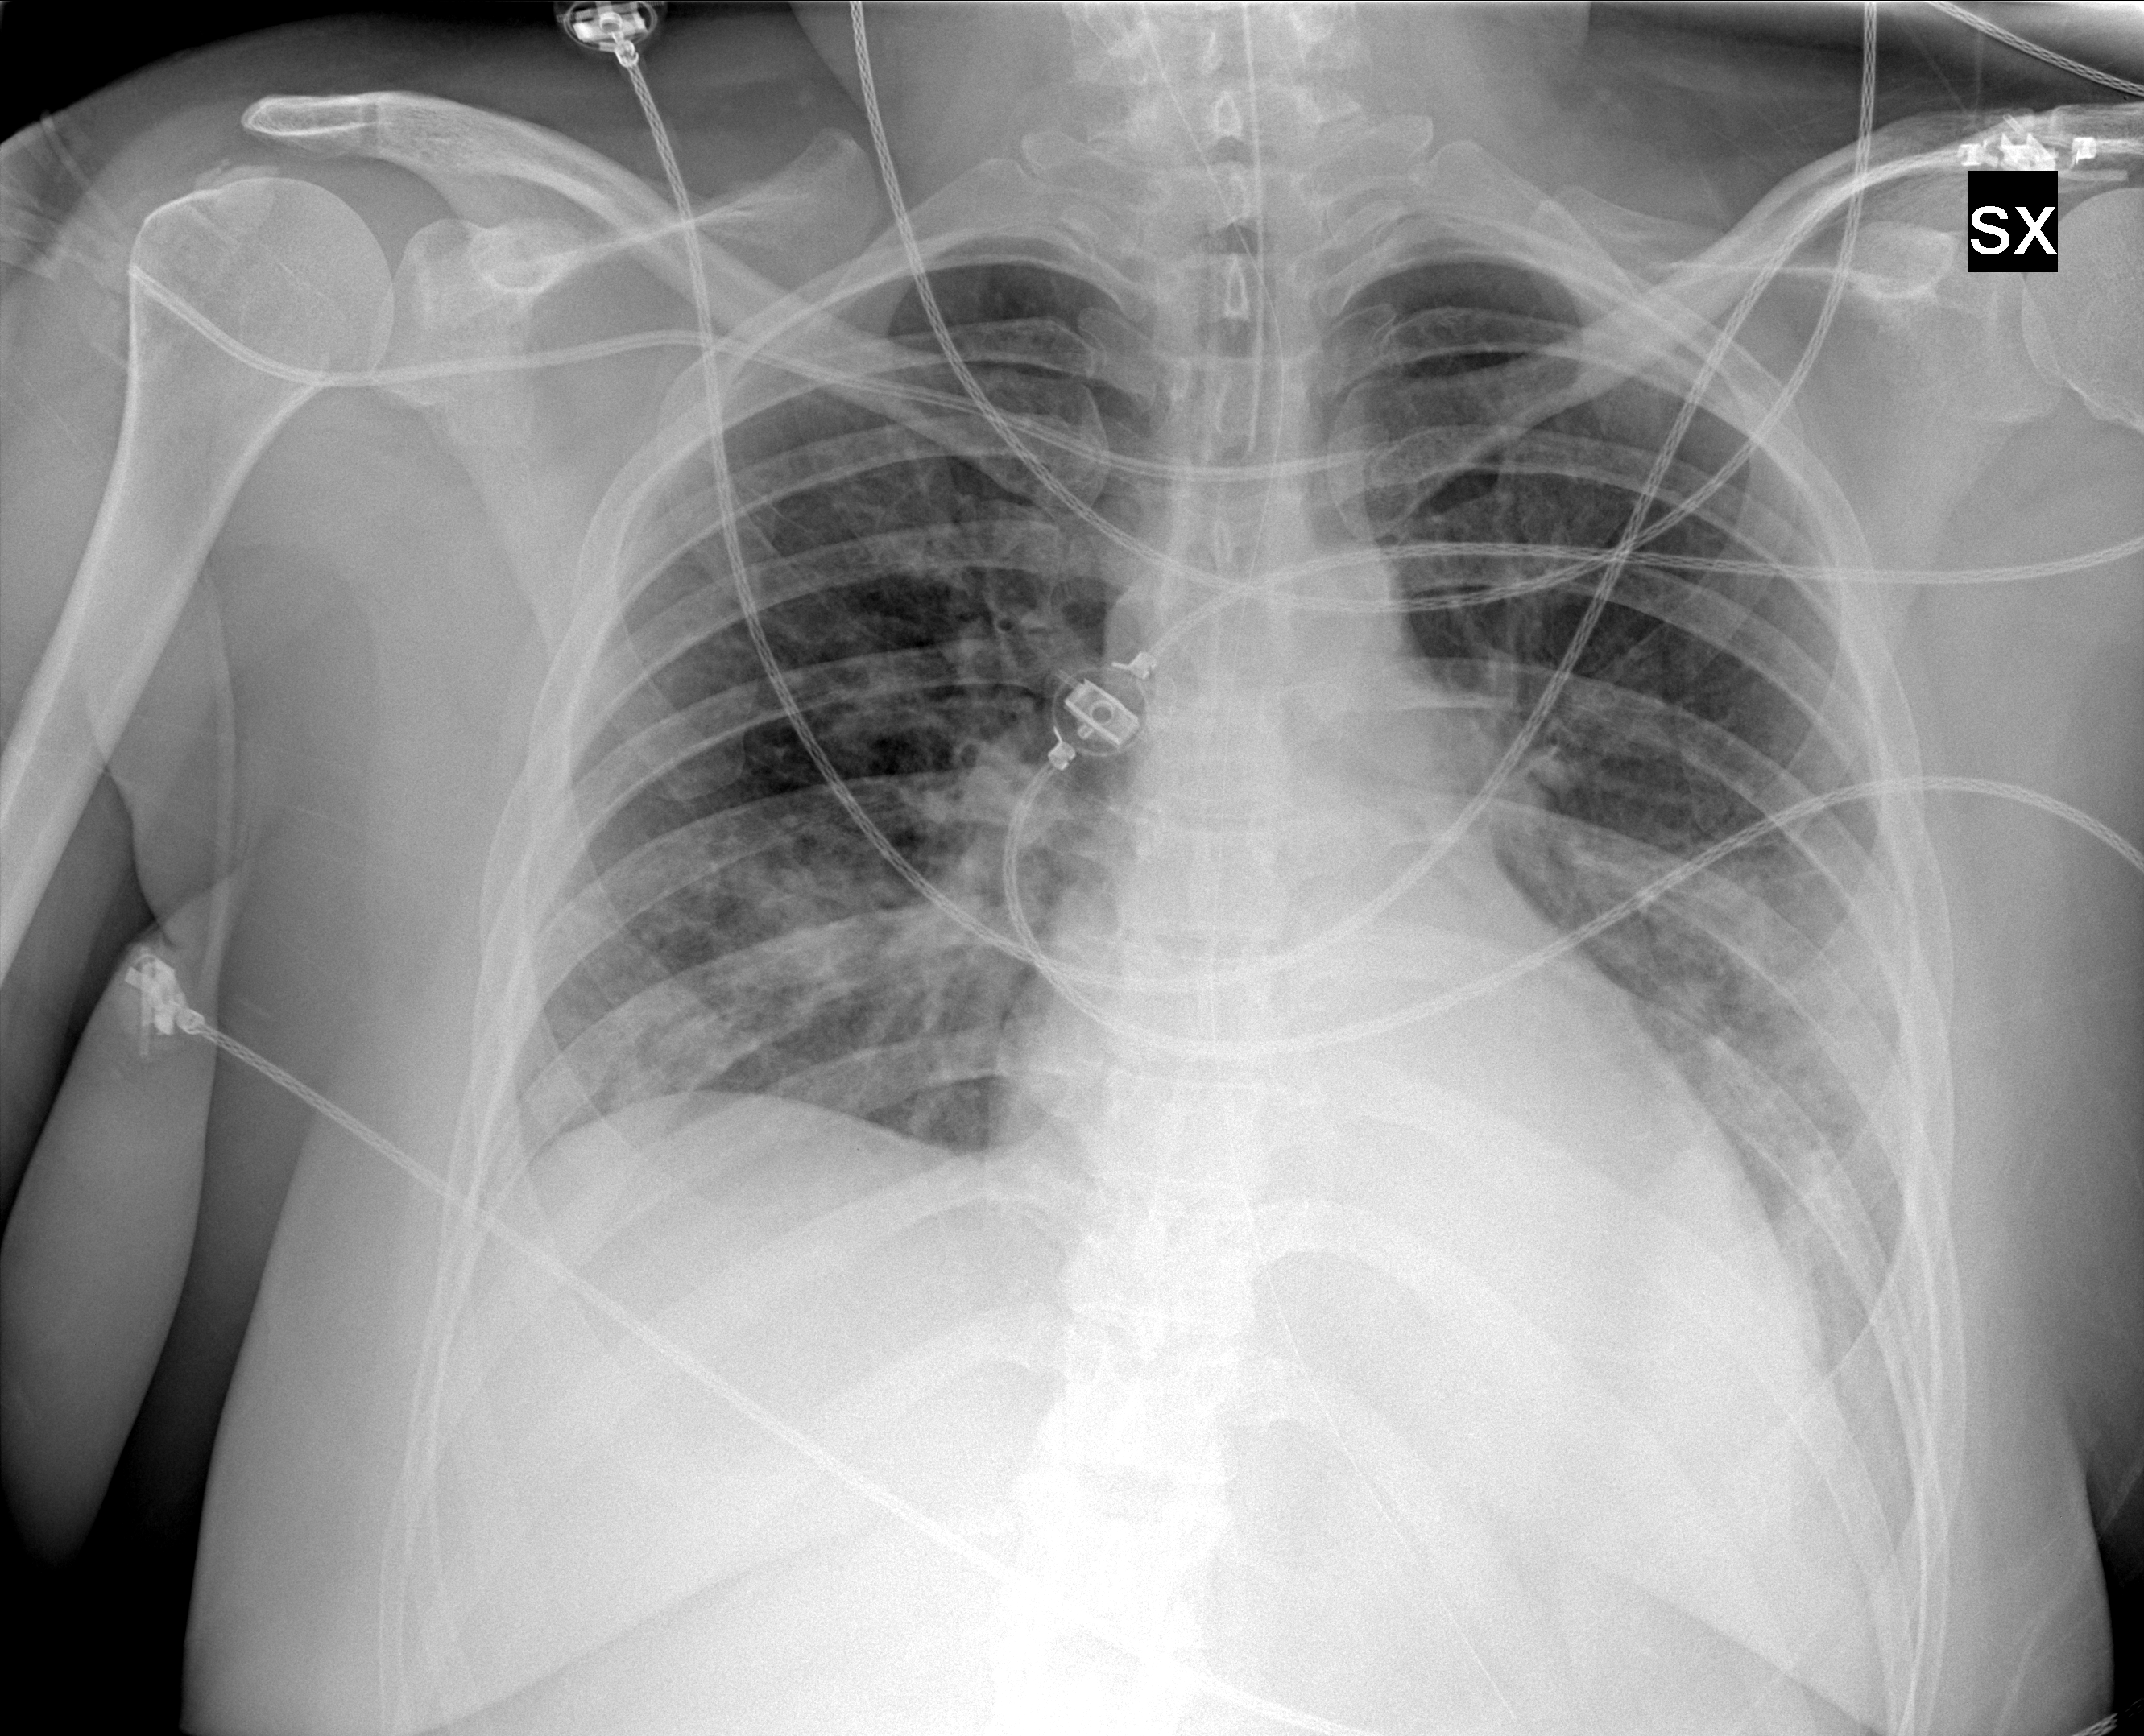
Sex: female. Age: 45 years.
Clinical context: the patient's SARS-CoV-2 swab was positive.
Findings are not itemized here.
Chest radiograph, anteroposterior (AP) view.
A radiological abnormality was recorded on review by radiologists.